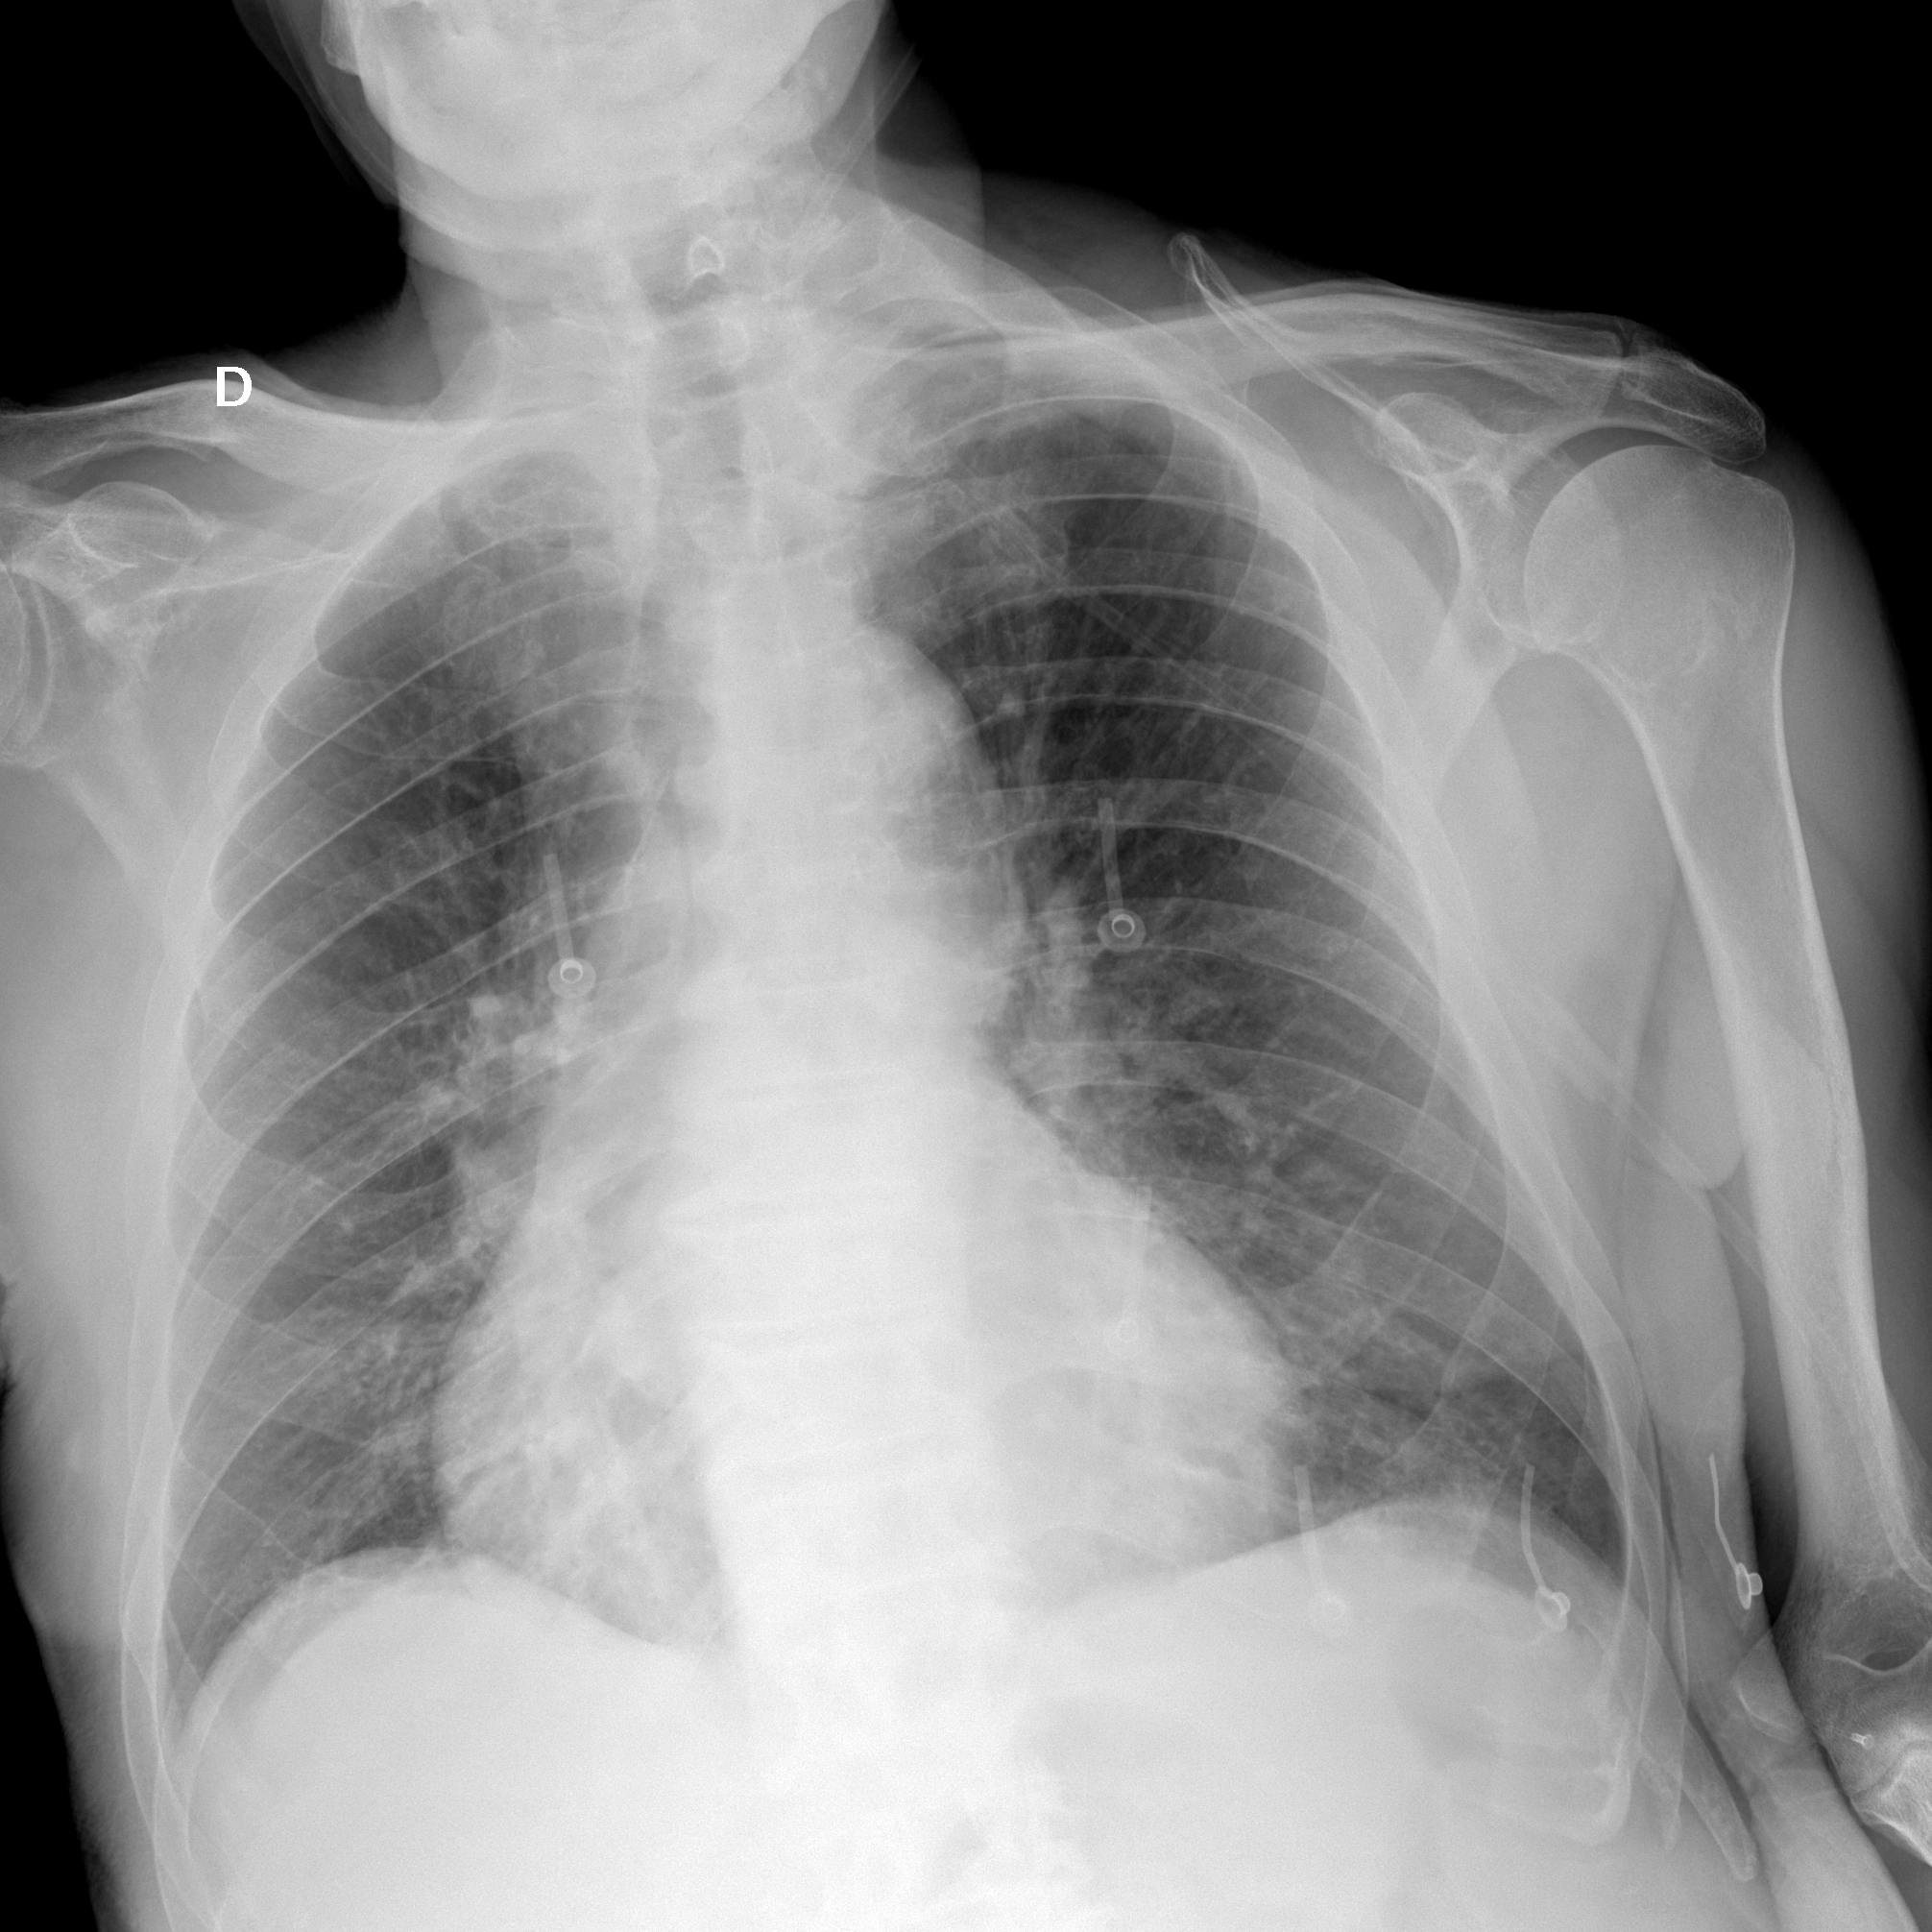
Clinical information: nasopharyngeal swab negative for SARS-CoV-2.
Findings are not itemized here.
Study: chest X-ray
View: AP
Finding label: no apparent lung finding recorded